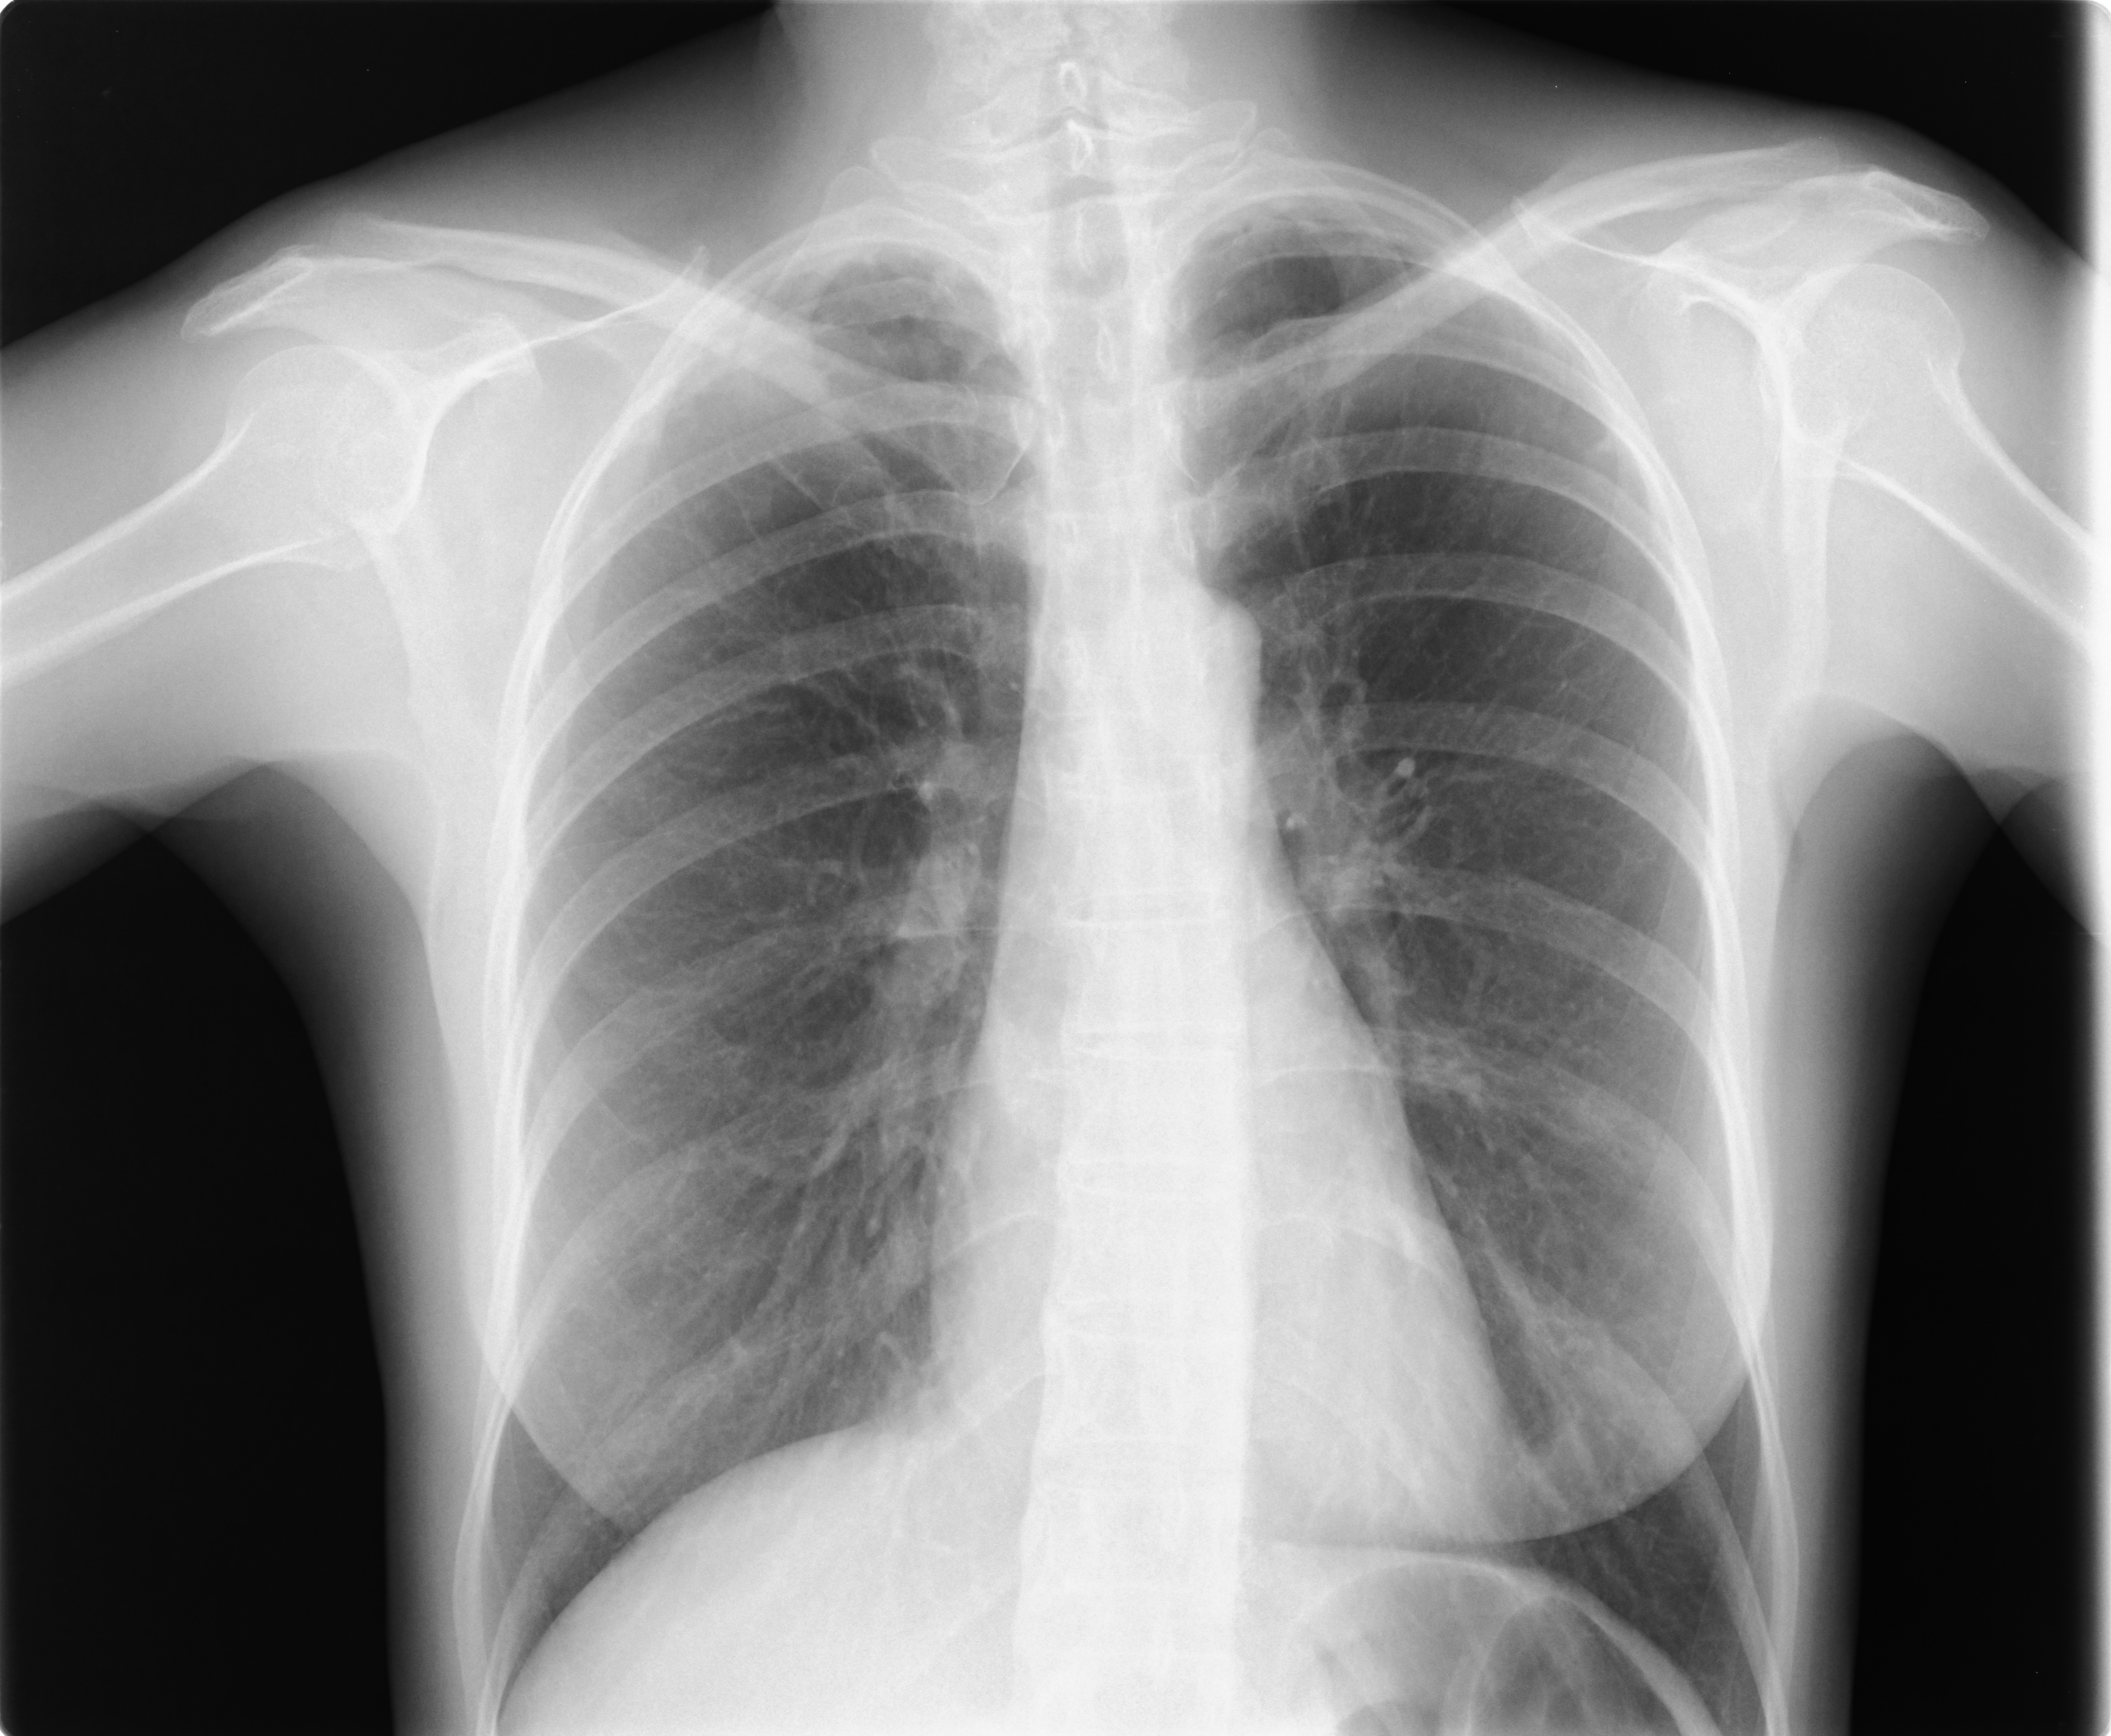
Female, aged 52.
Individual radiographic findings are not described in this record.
Radiograph of the thorax.
The patient tested negative for COVID-19 on a nasopharyngeal swab.
The radiologists saw no apparent lung abnormality.